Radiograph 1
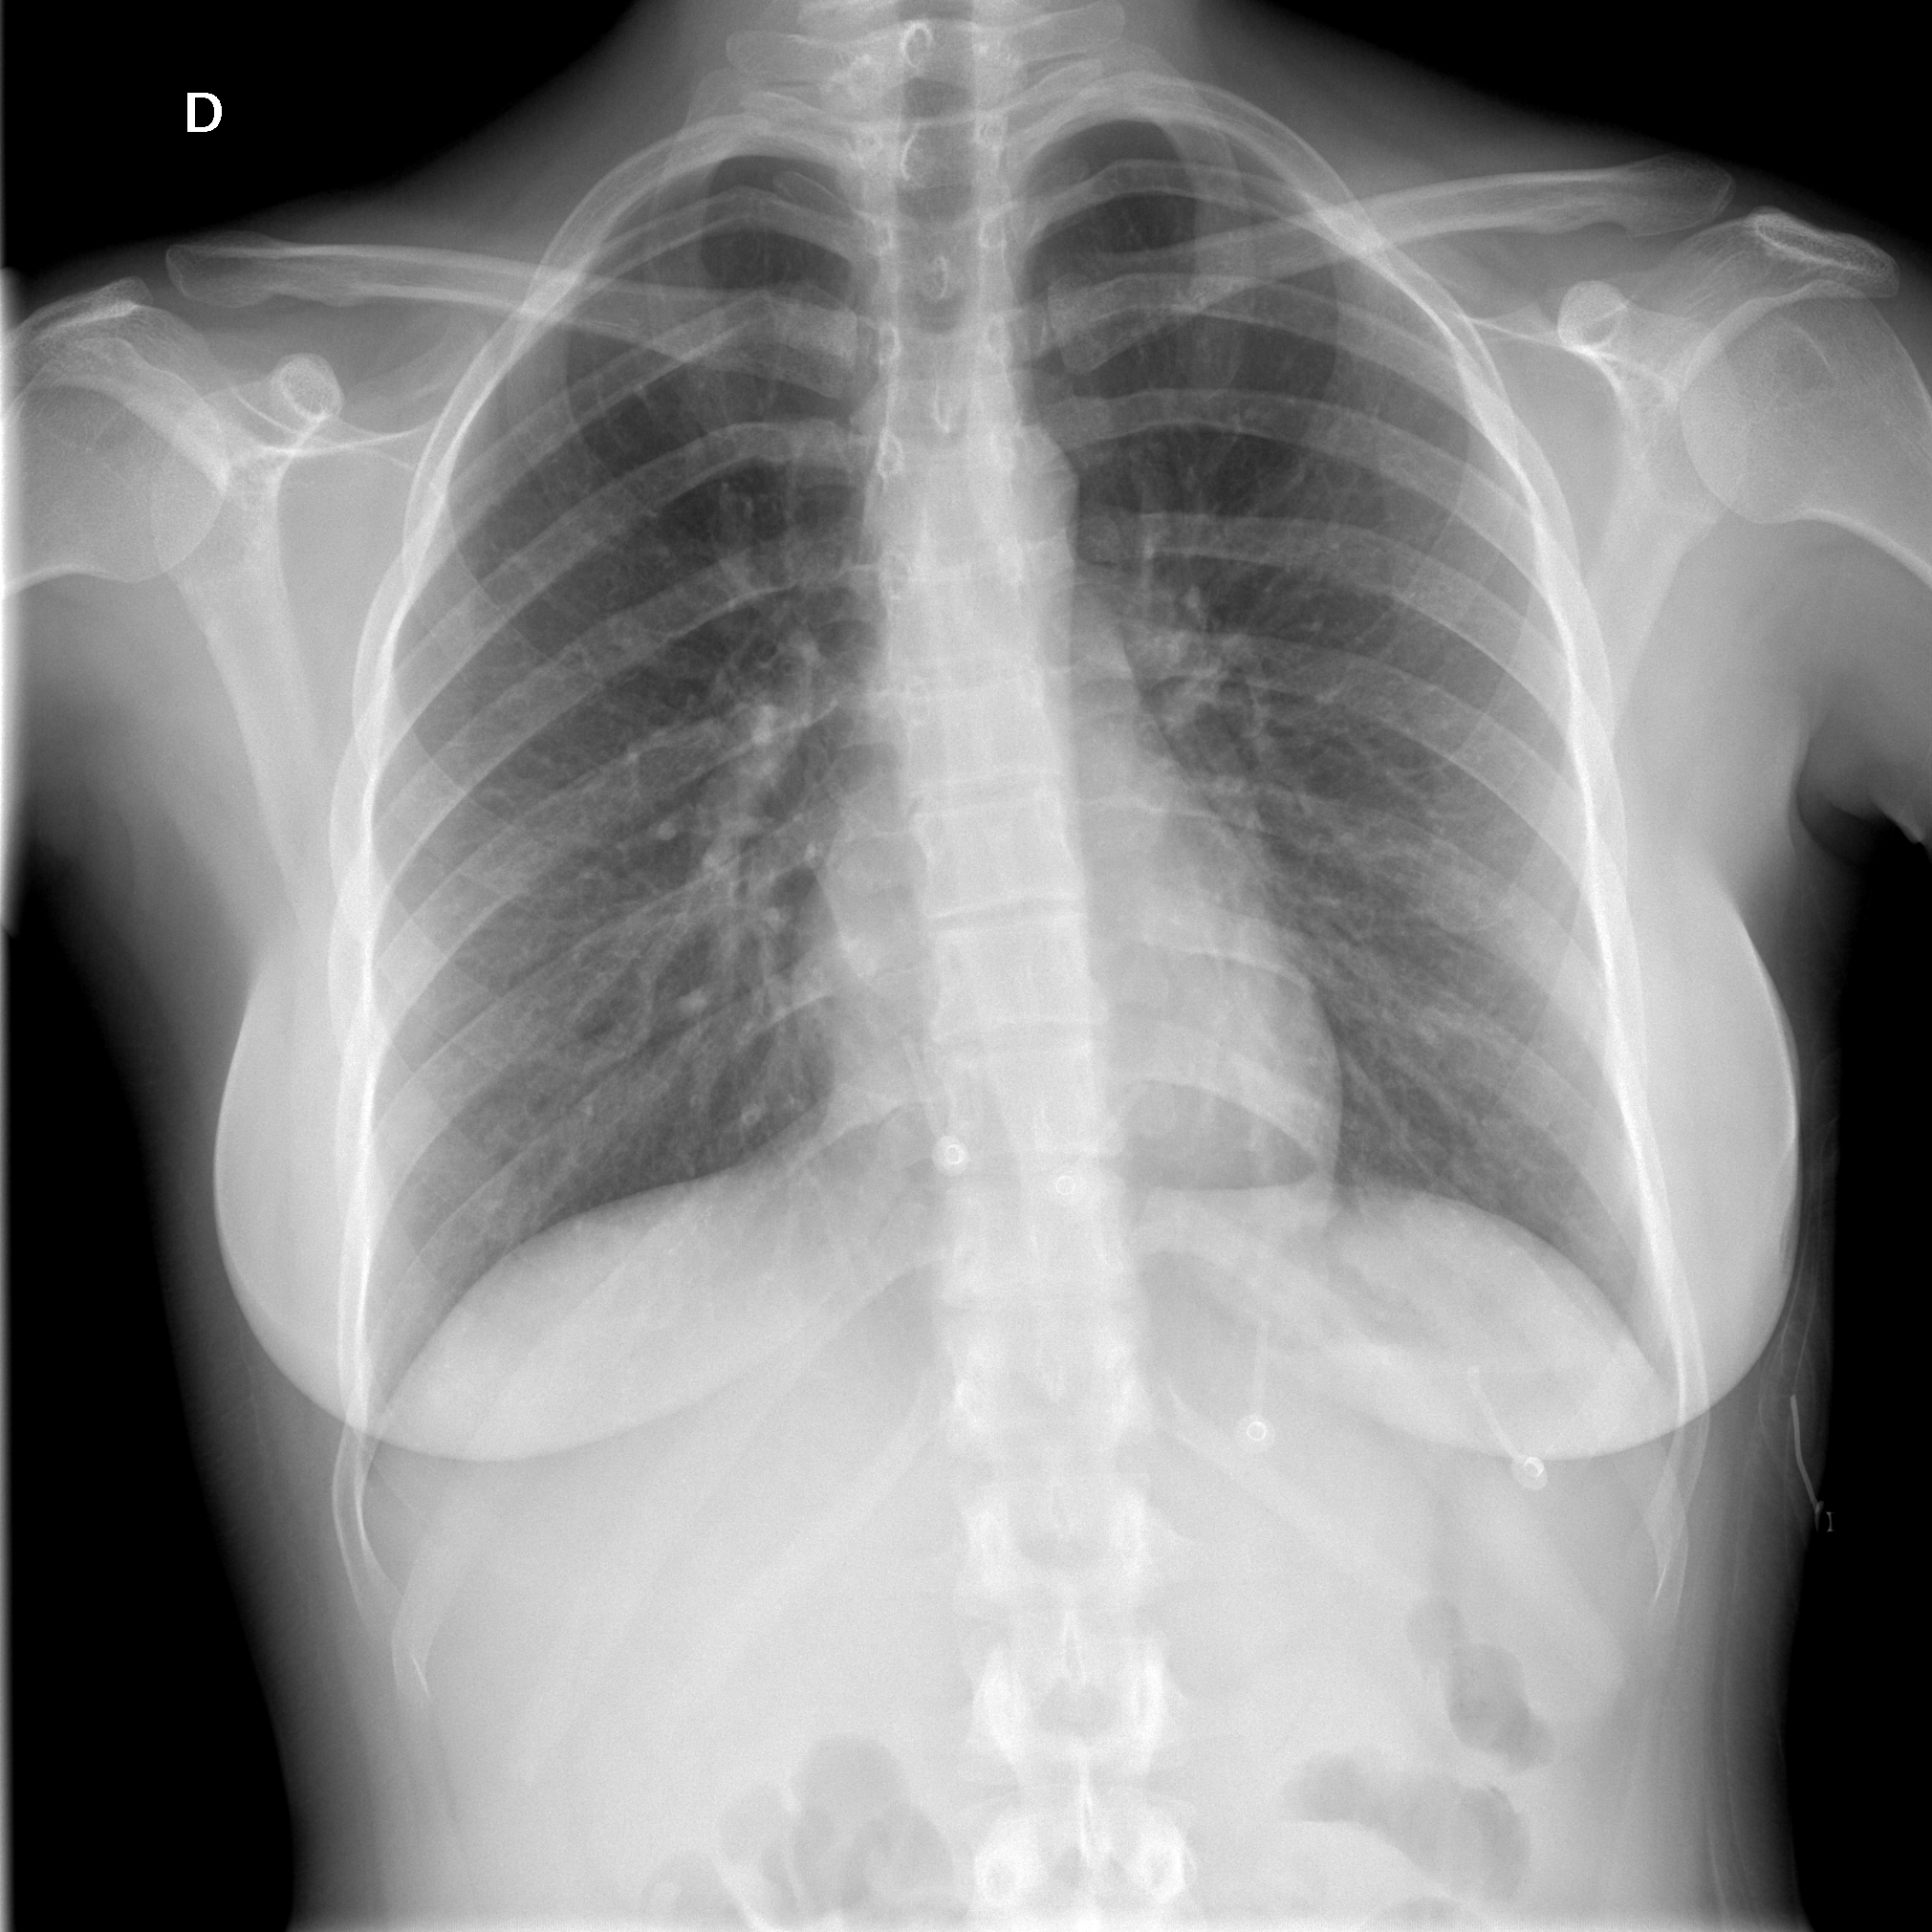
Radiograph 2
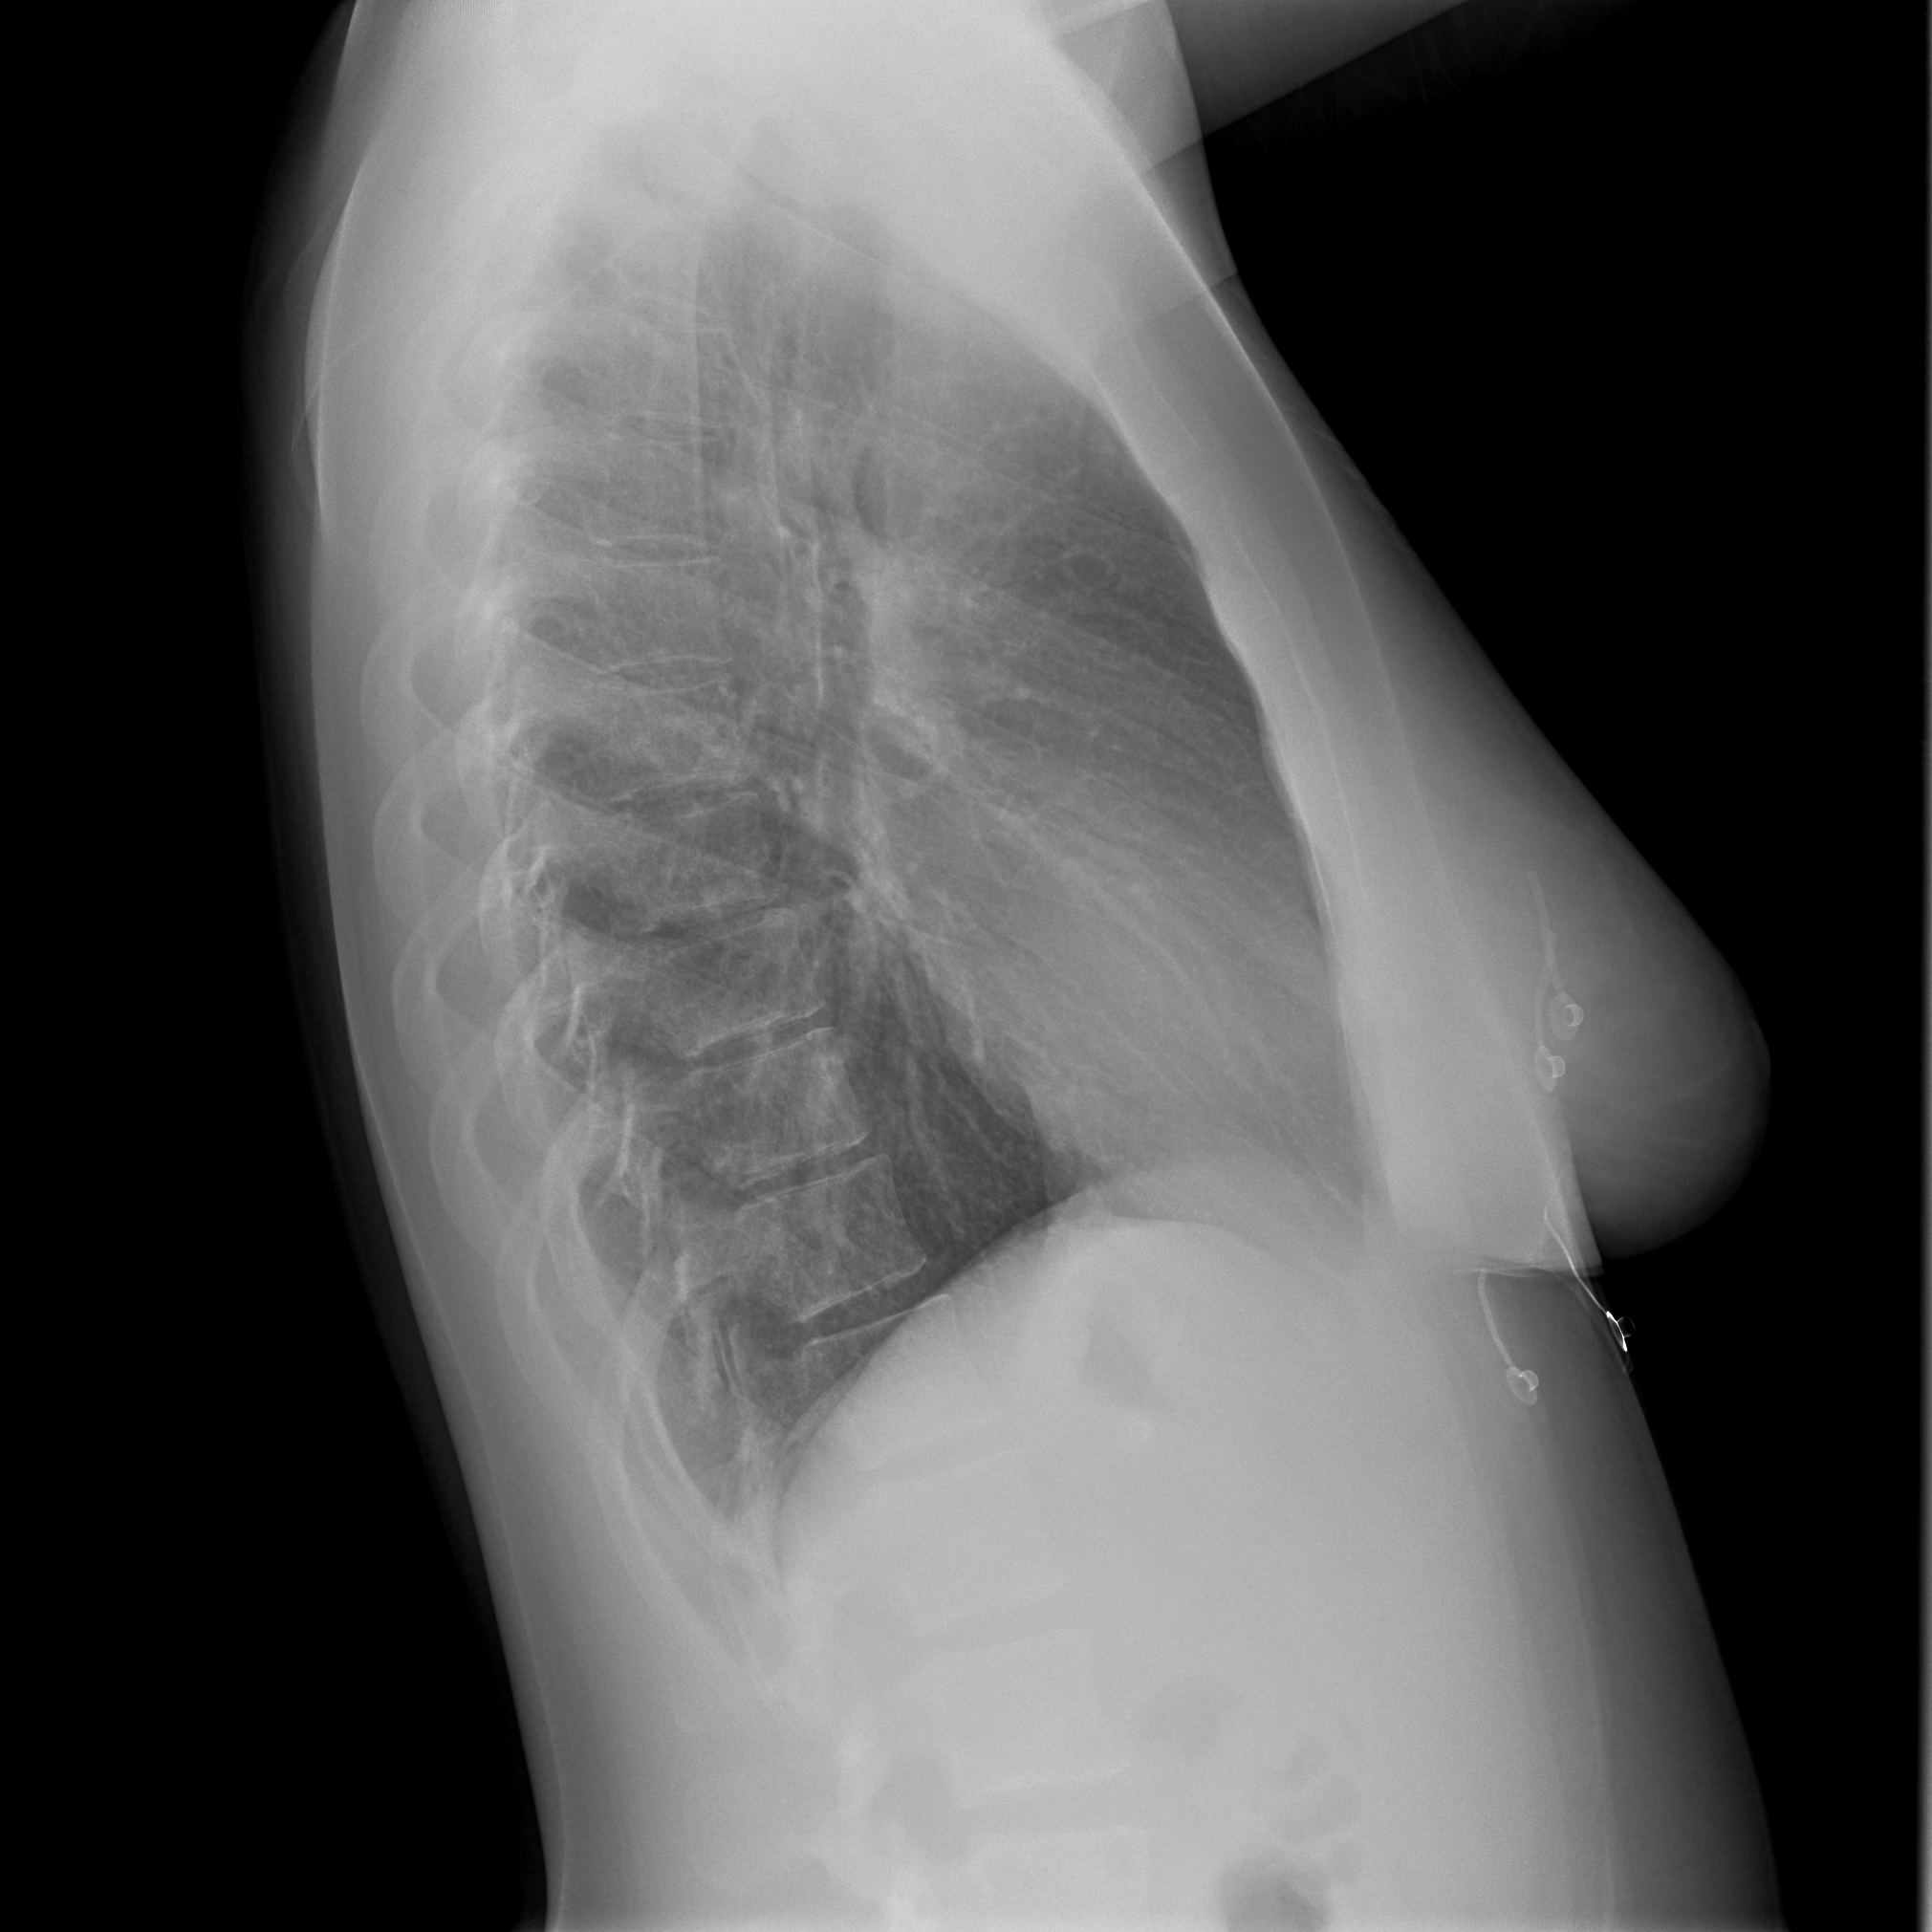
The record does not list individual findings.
Examination: chest radiography. Views: PA (Radiograph 1), lateral (Radiograph 2).
SARS-CoV-2 swab:
Negative (virus not detected).
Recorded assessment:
No apparent lung abnormality.